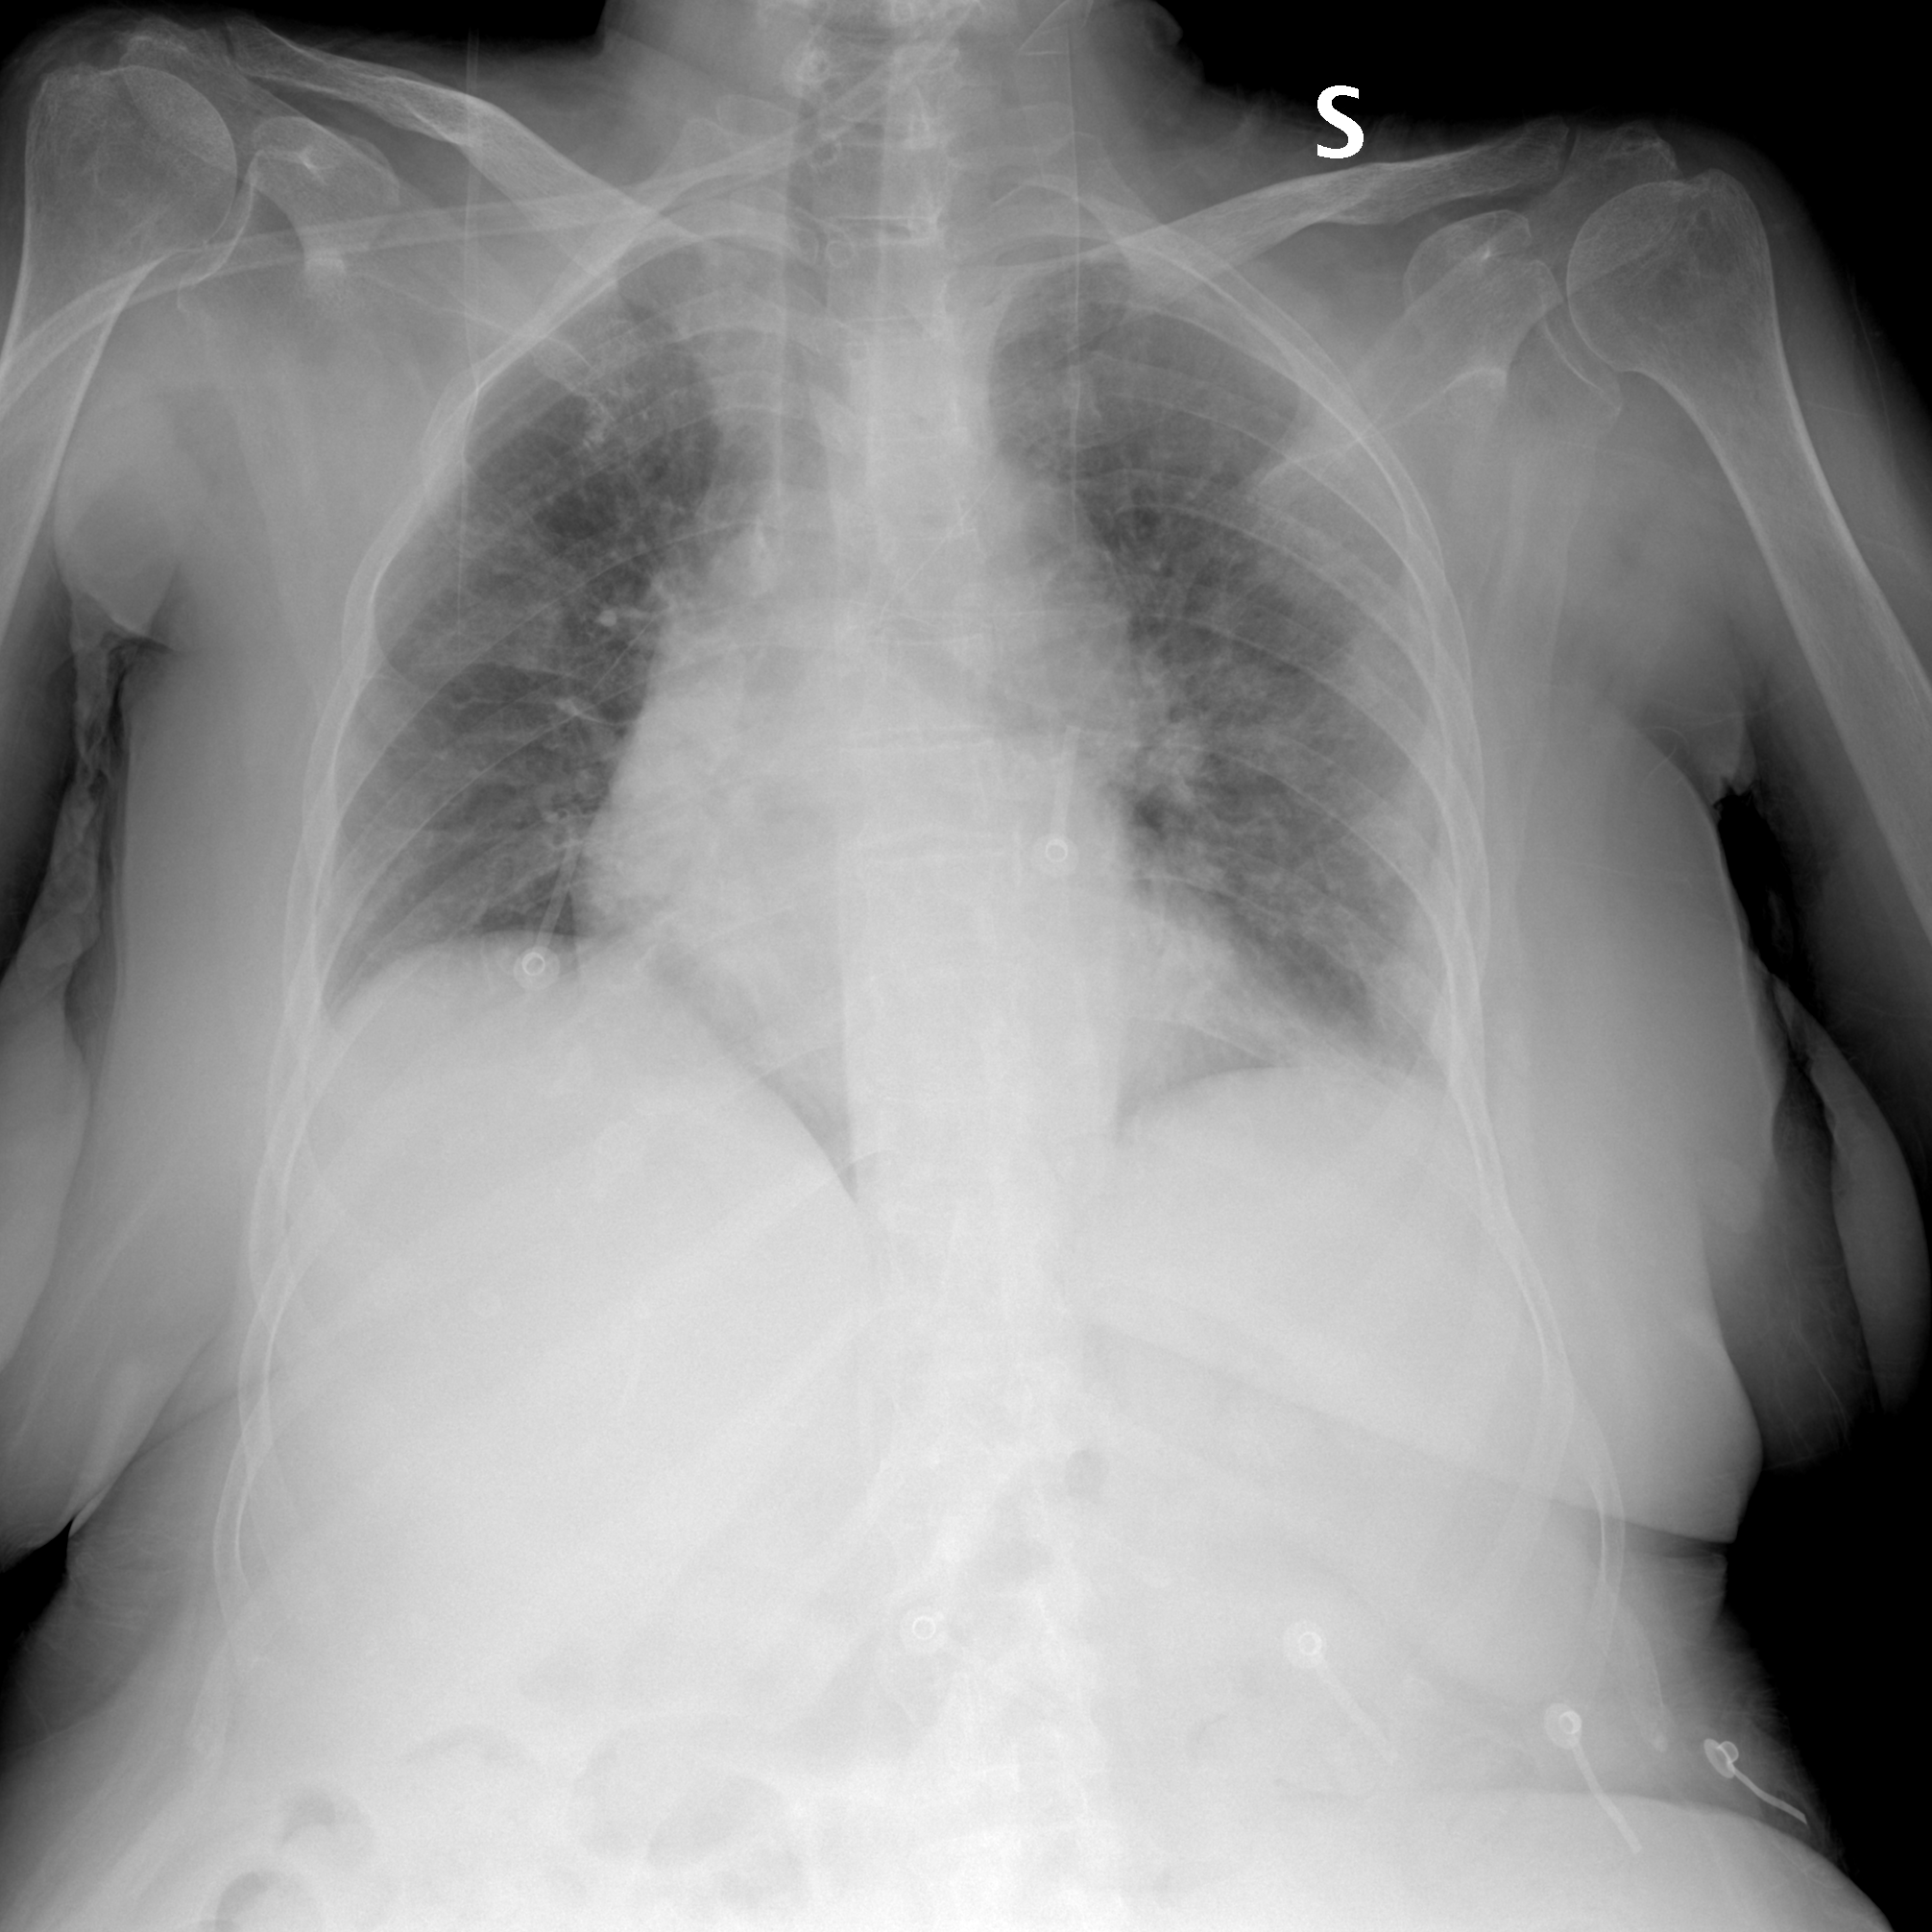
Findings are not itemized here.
This is a chest radiograph in the AP projection.
The nasopharyngeal swab was positive for SARS-CoV-2.